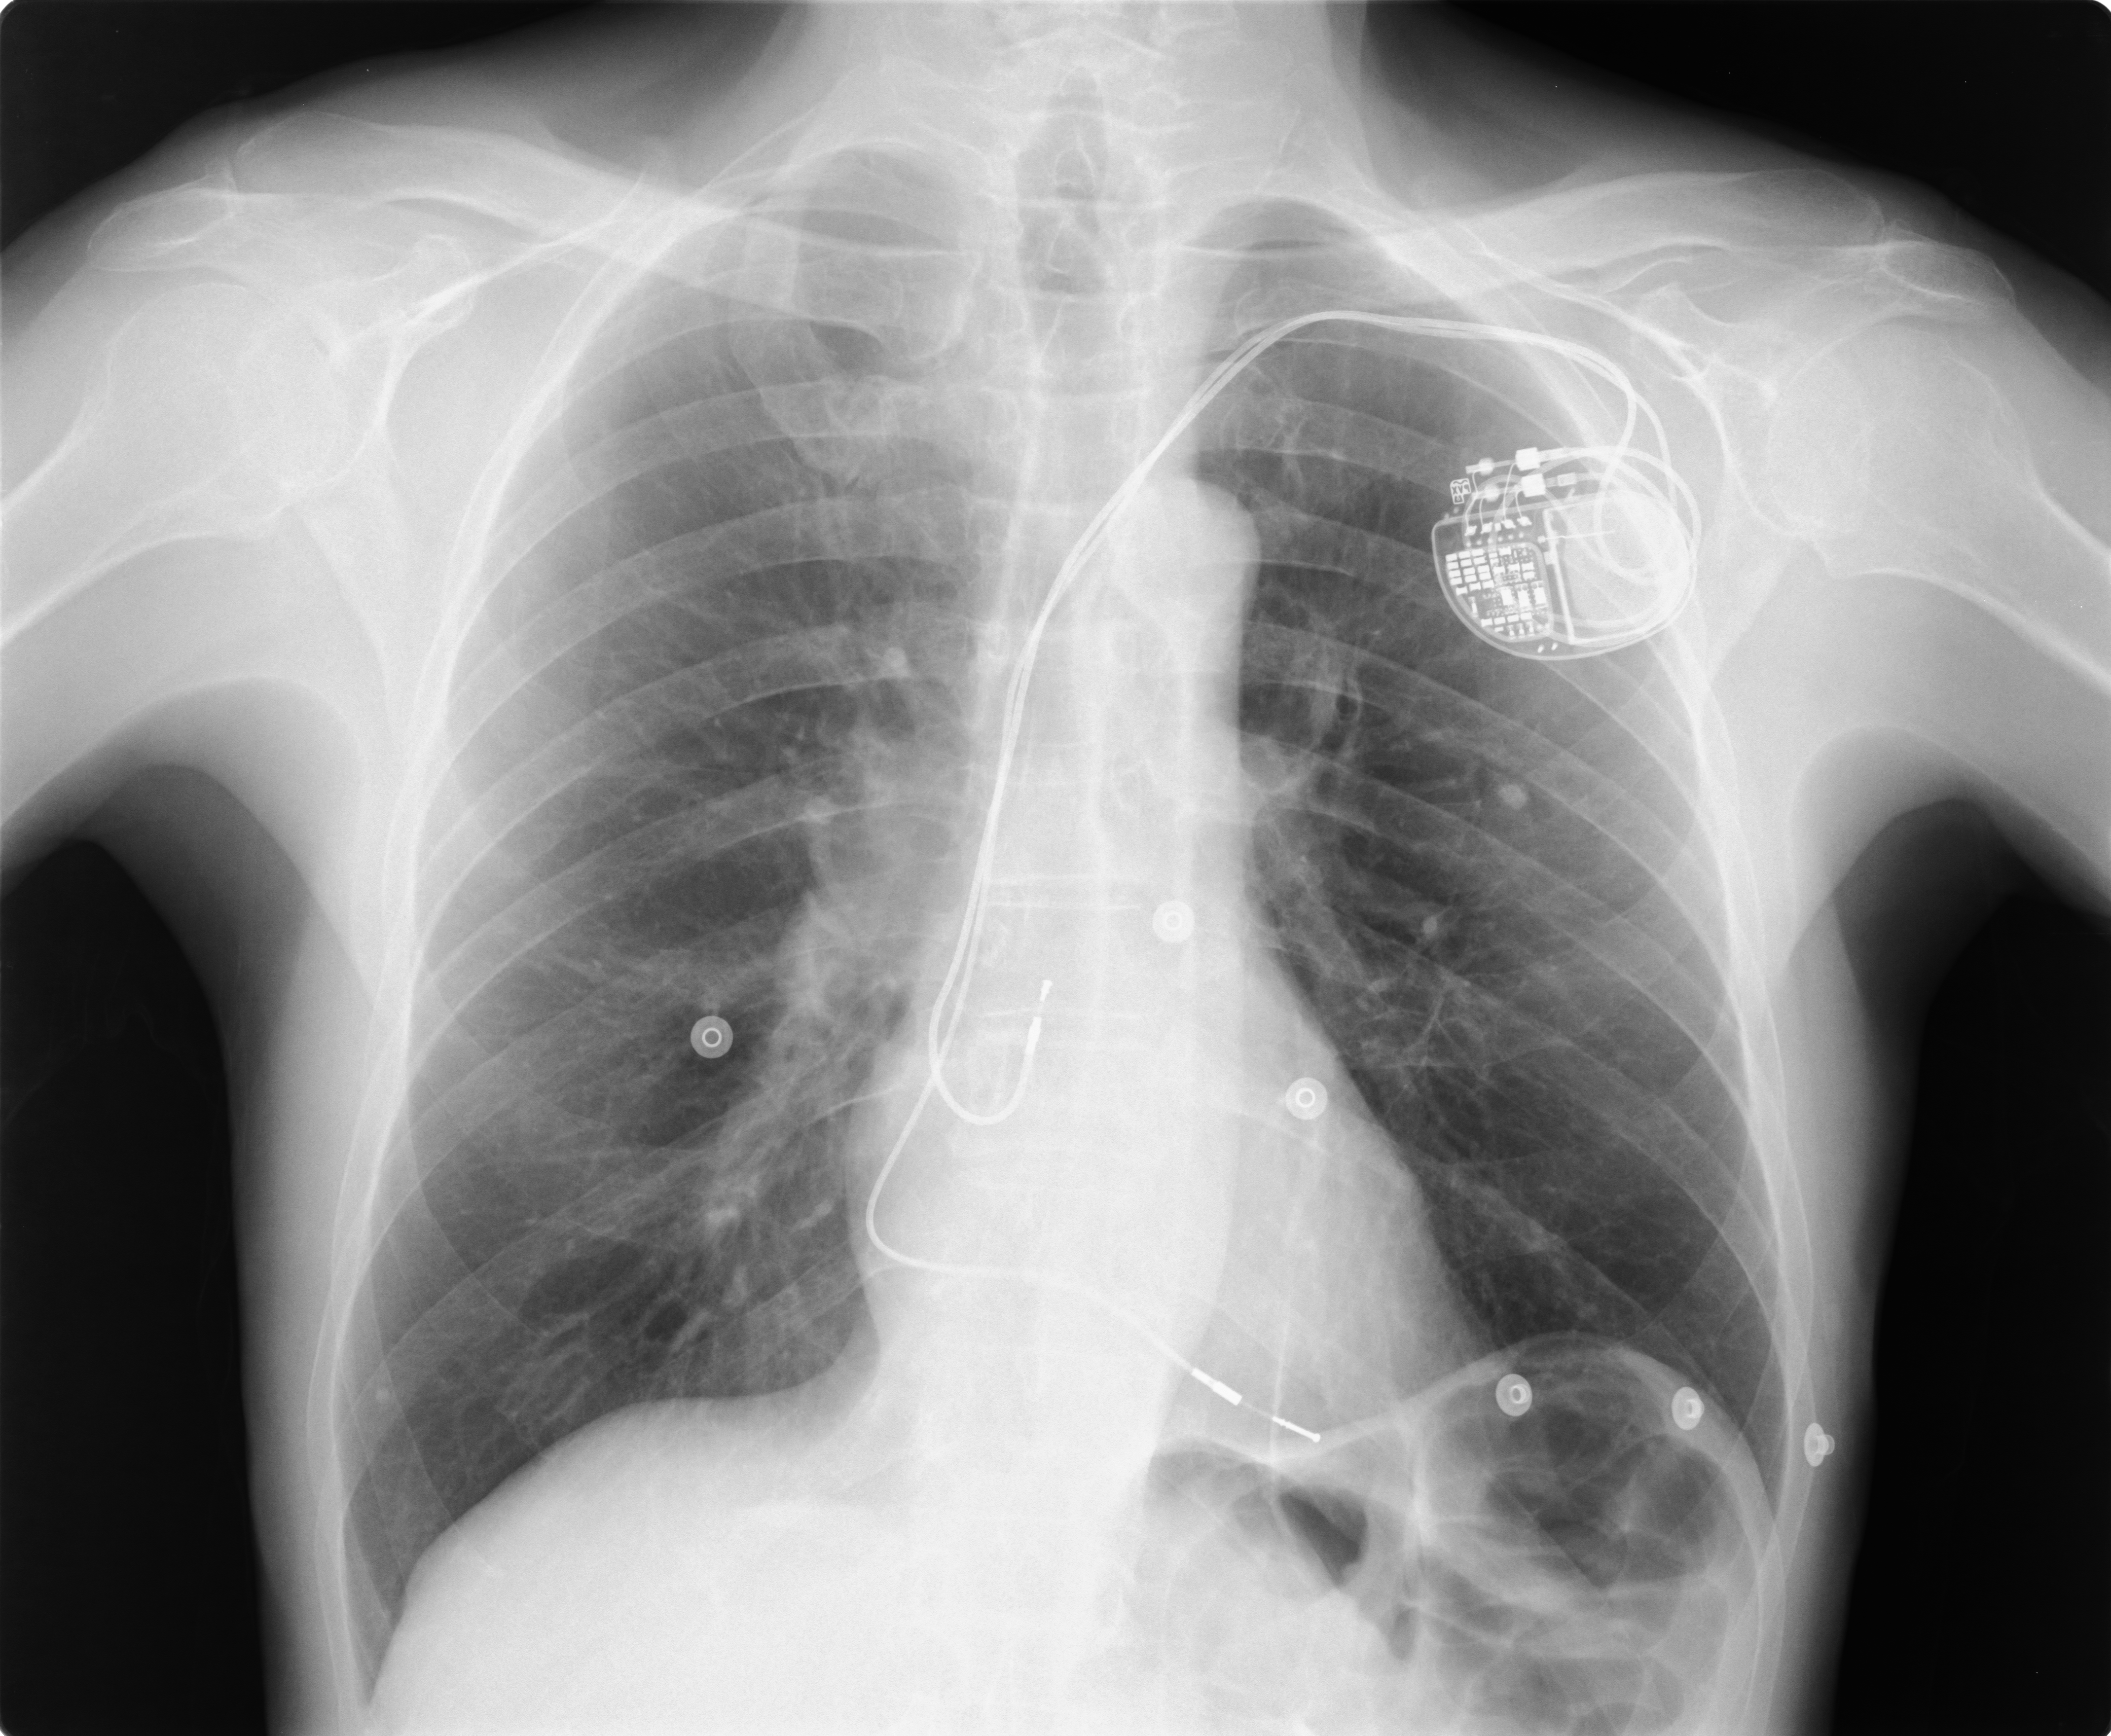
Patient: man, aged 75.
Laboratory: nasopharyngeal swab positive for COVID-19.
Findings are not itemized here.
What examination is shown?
Chest X-ray.
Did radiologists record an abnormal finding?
No. Review by radiologists found no apparent lung pathology.